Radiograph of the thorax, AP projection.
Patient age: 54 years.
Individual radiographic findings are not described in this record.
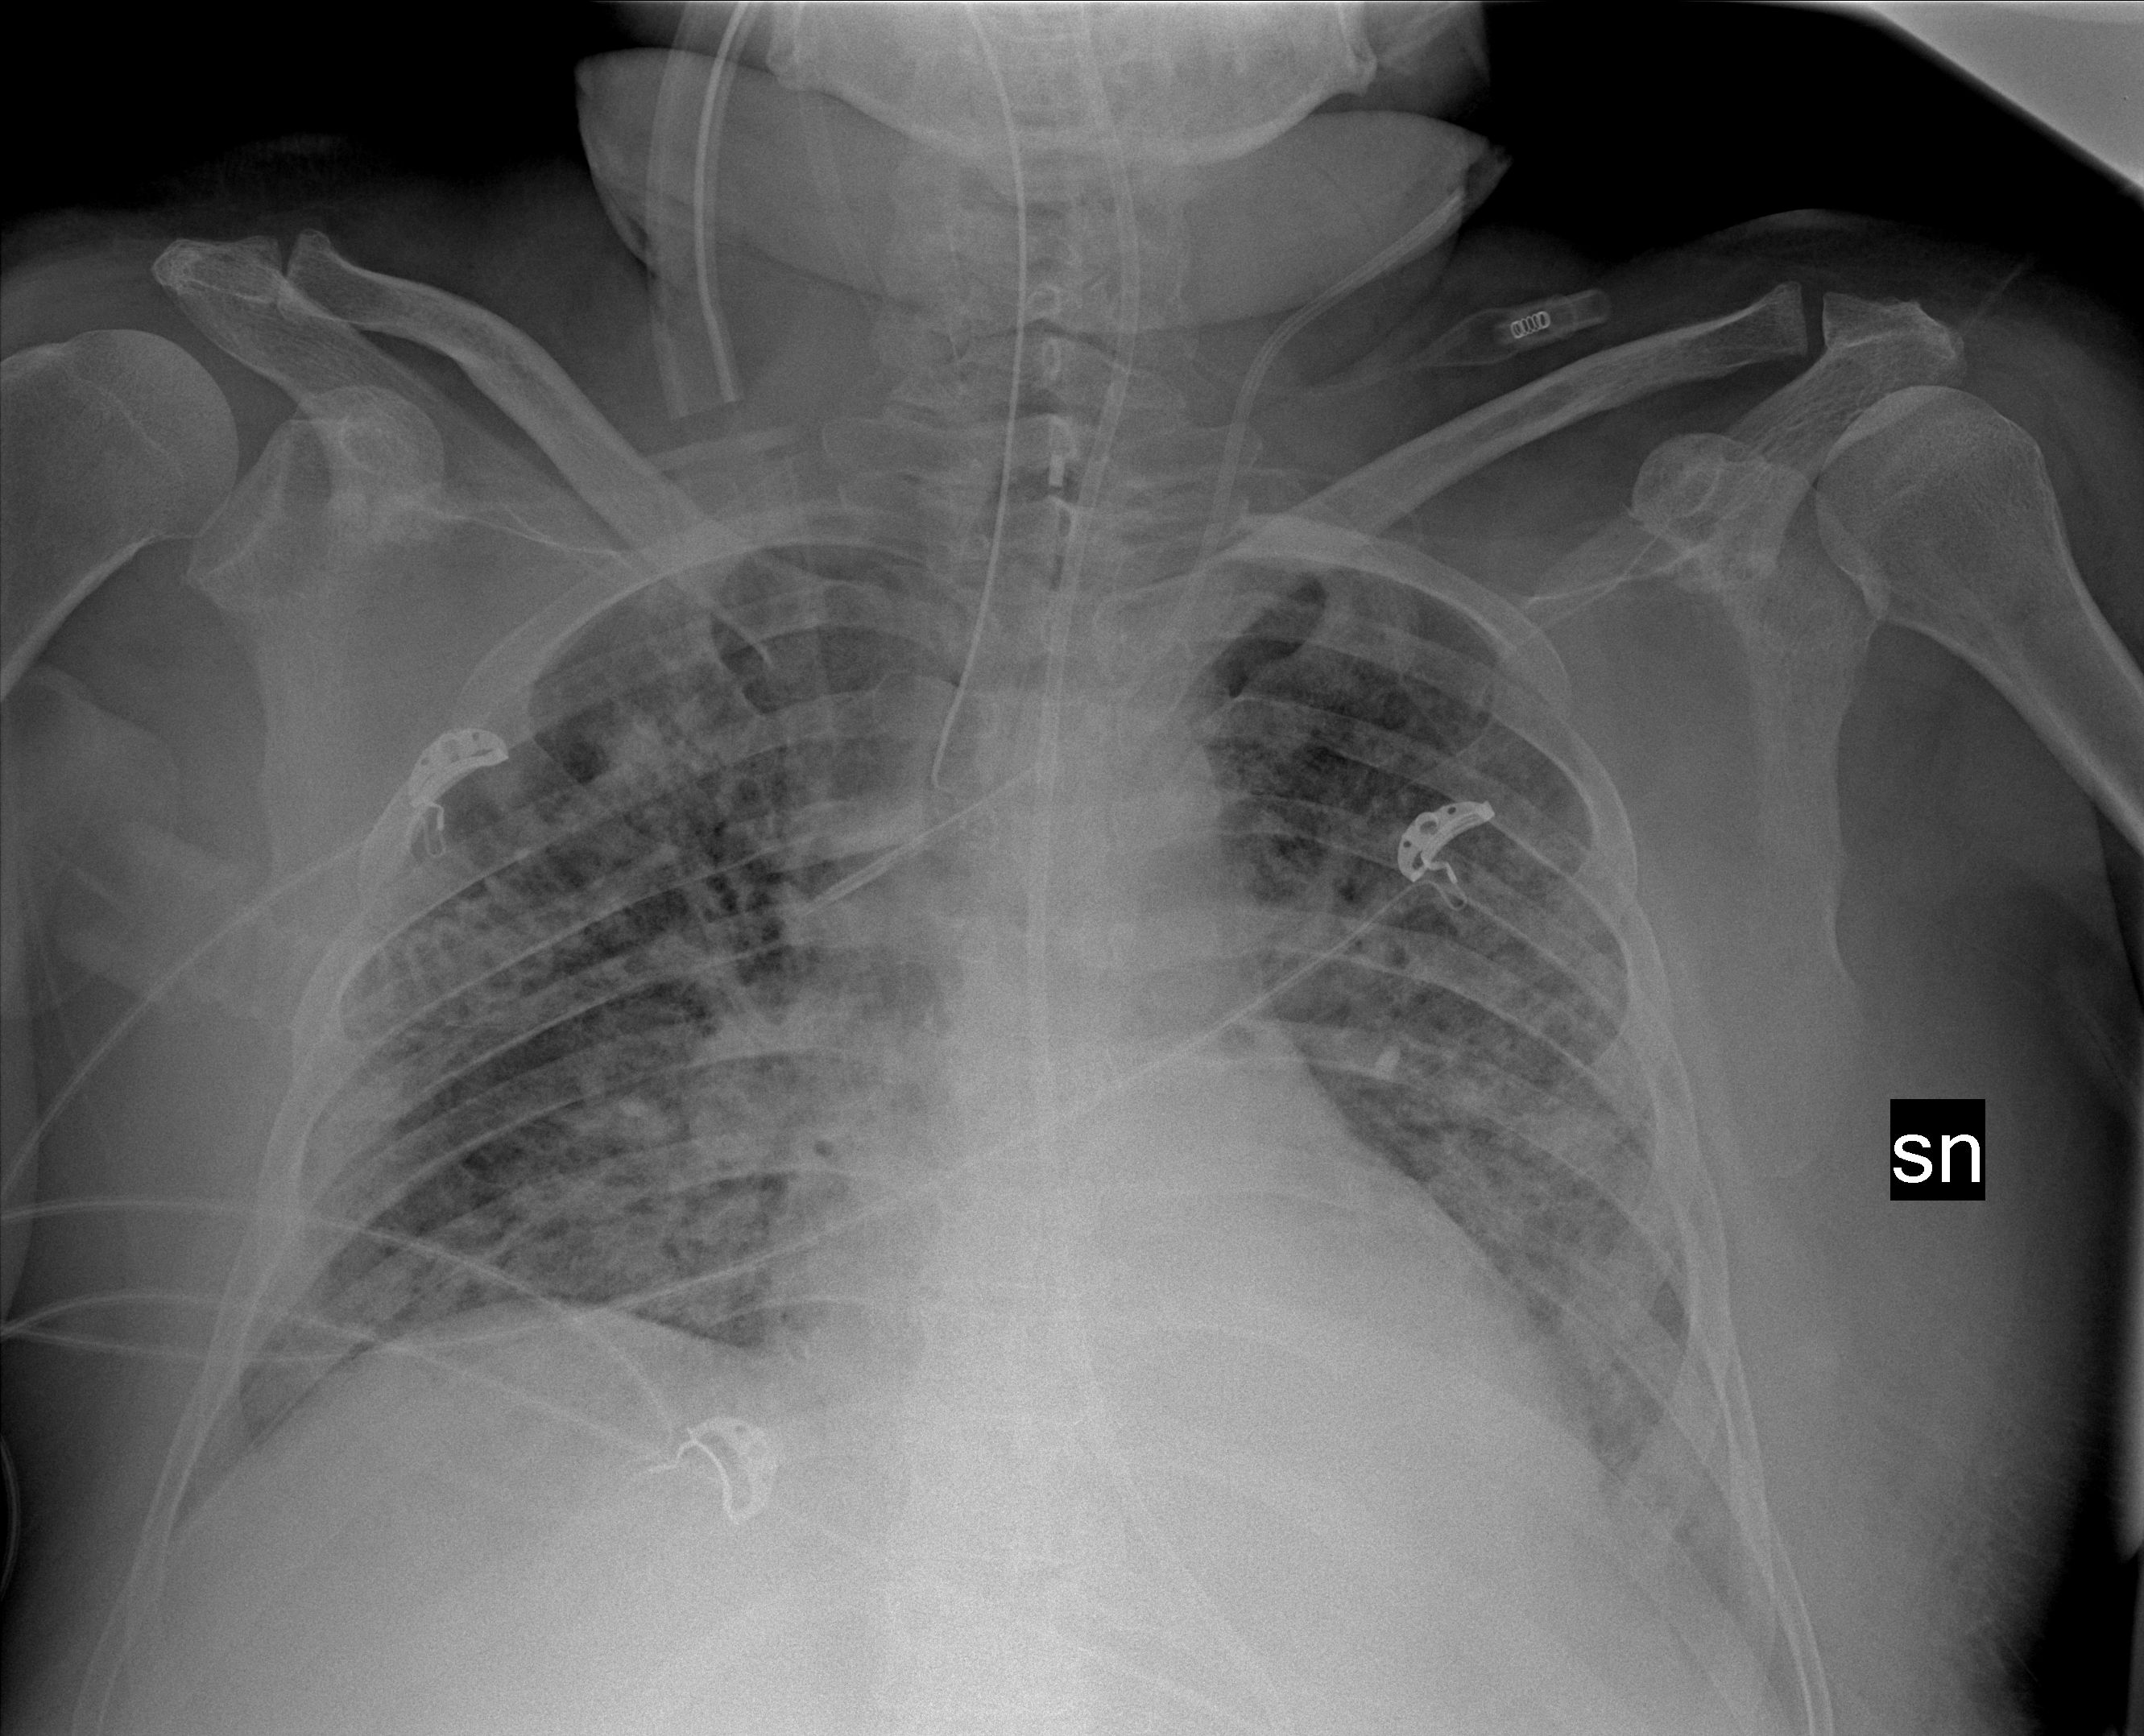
{"patient_sex": "male", "radiologist_label": "abnormal finding present", "sars_cov_2_swab": "positive (virus detected)"}